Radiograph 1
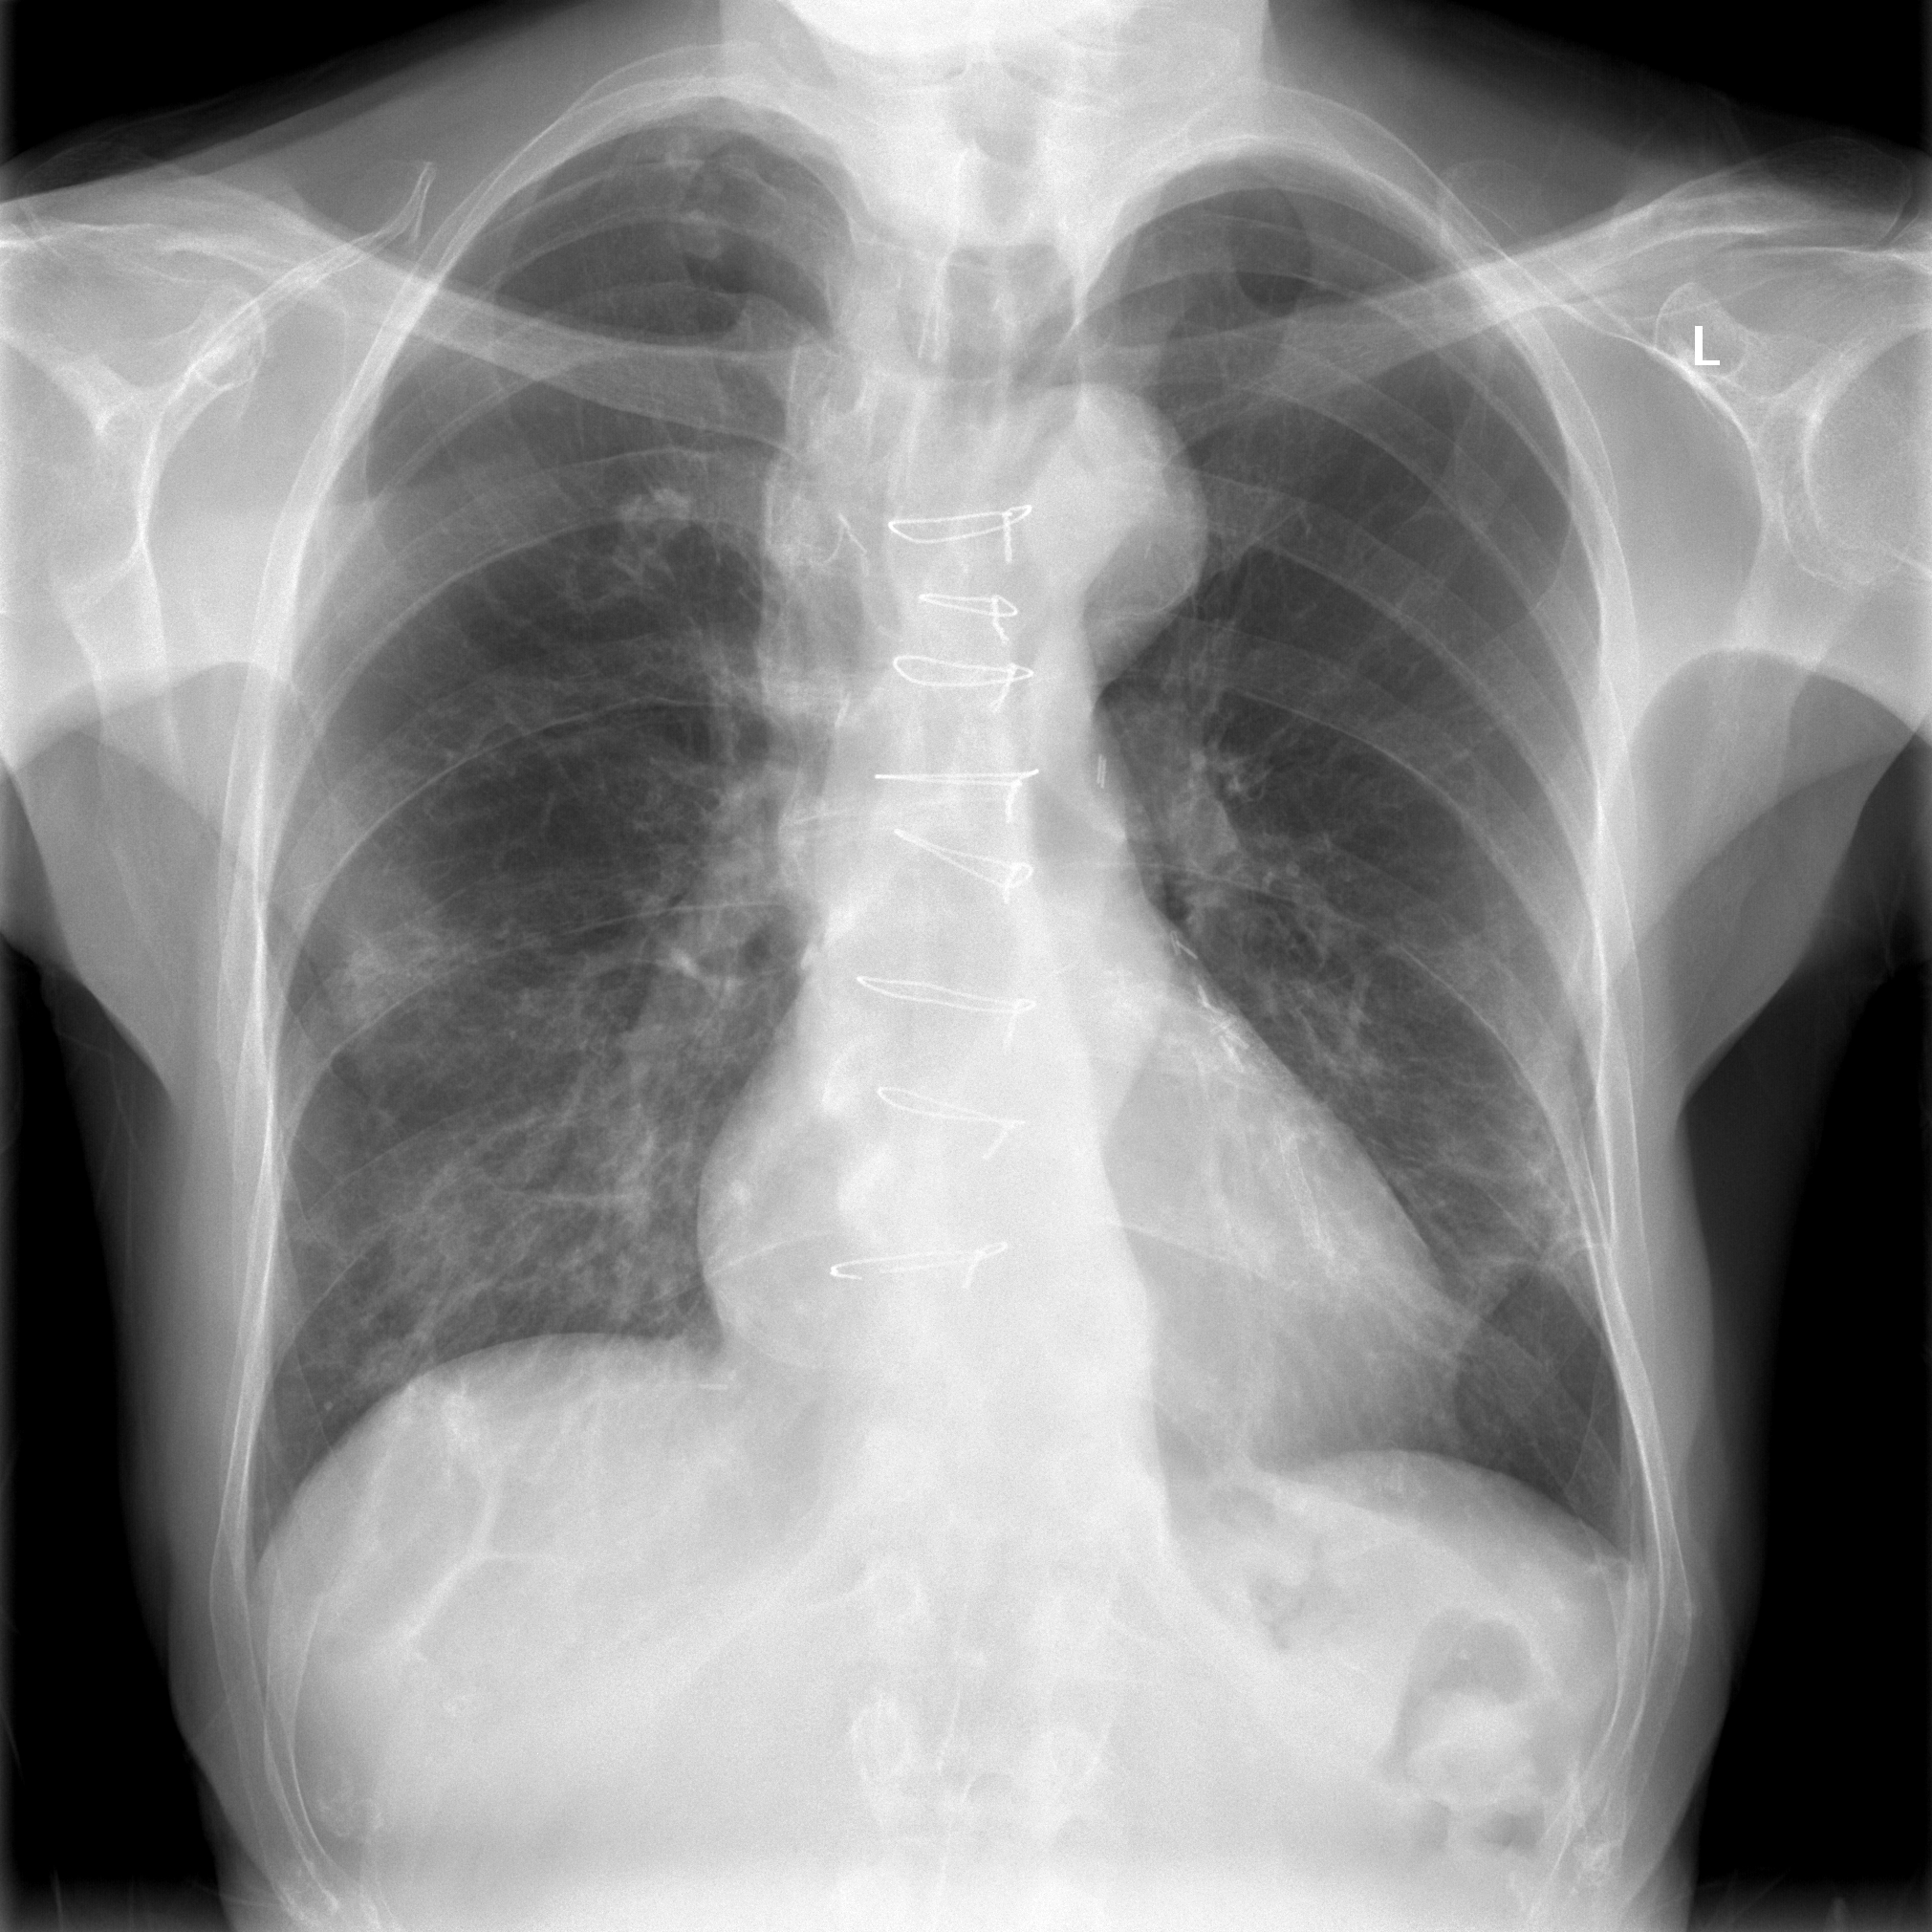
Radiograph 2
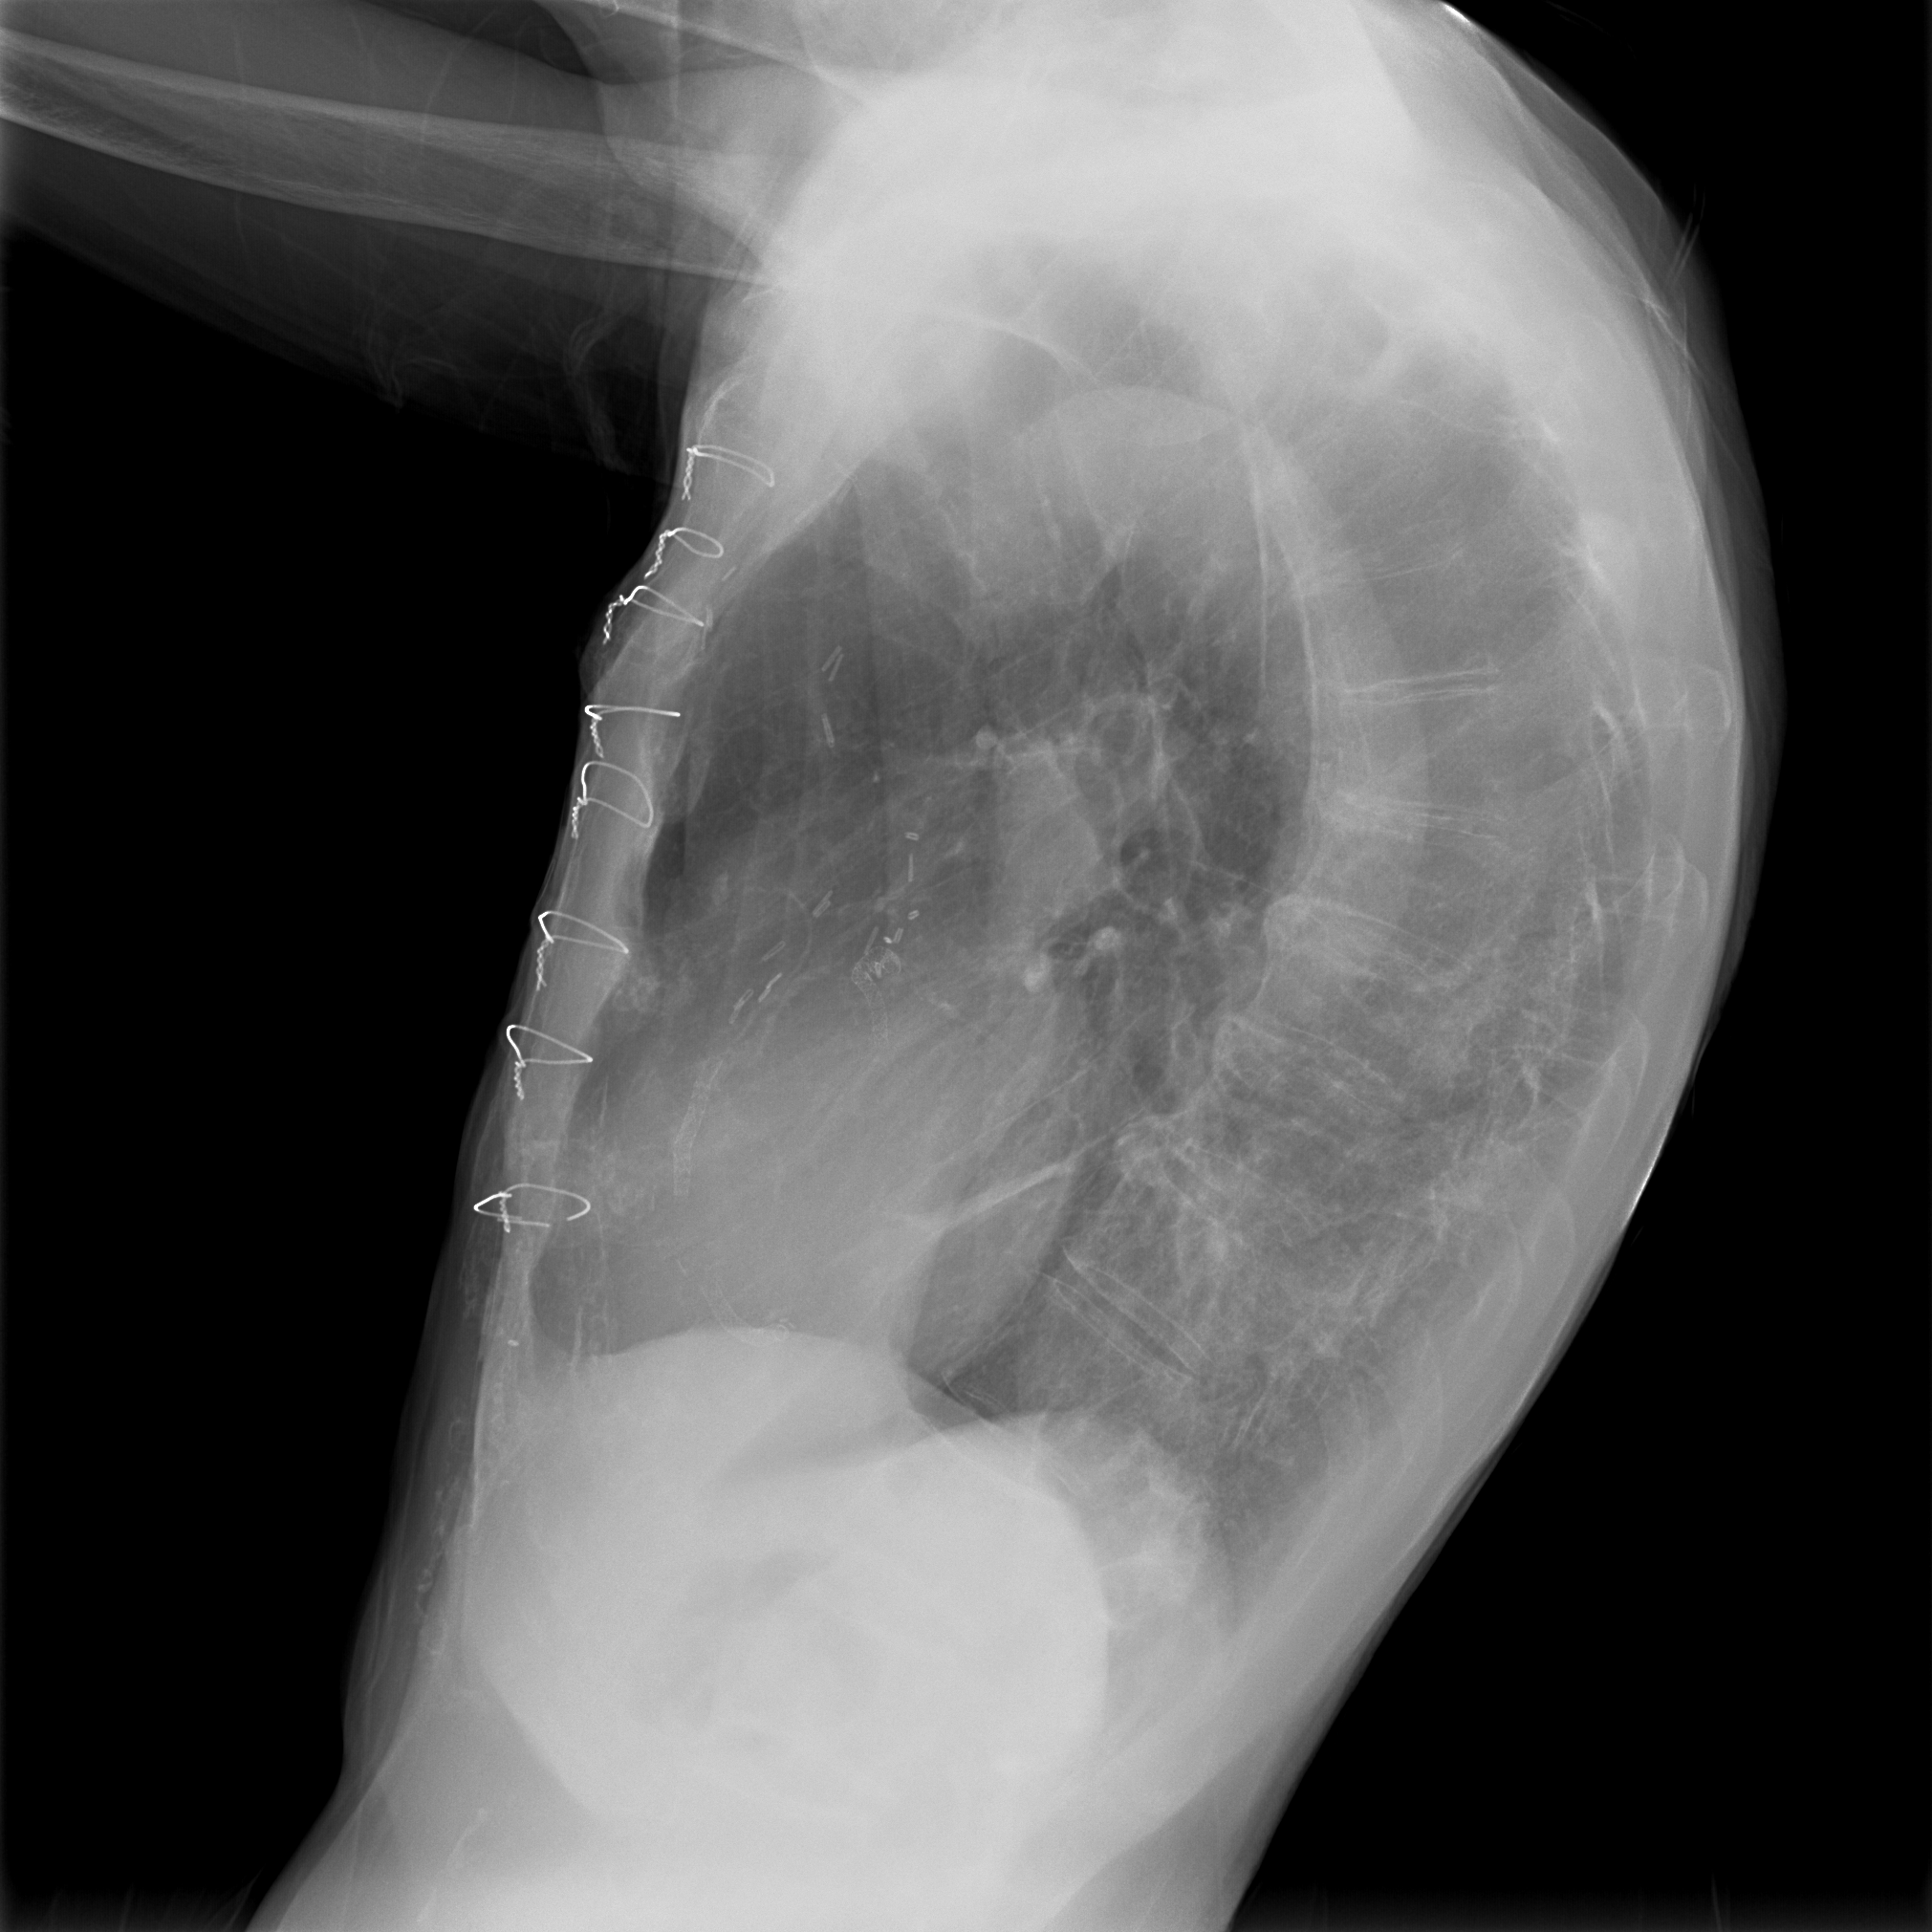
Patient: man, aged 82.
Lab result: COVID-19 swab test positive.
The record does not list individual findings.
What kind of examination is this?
Examination: chest radiography. Views: PA (Radiograph 1), lateral (Radiograph 2).
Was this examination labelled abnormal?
Yes. At least one radiological finding was recorded.